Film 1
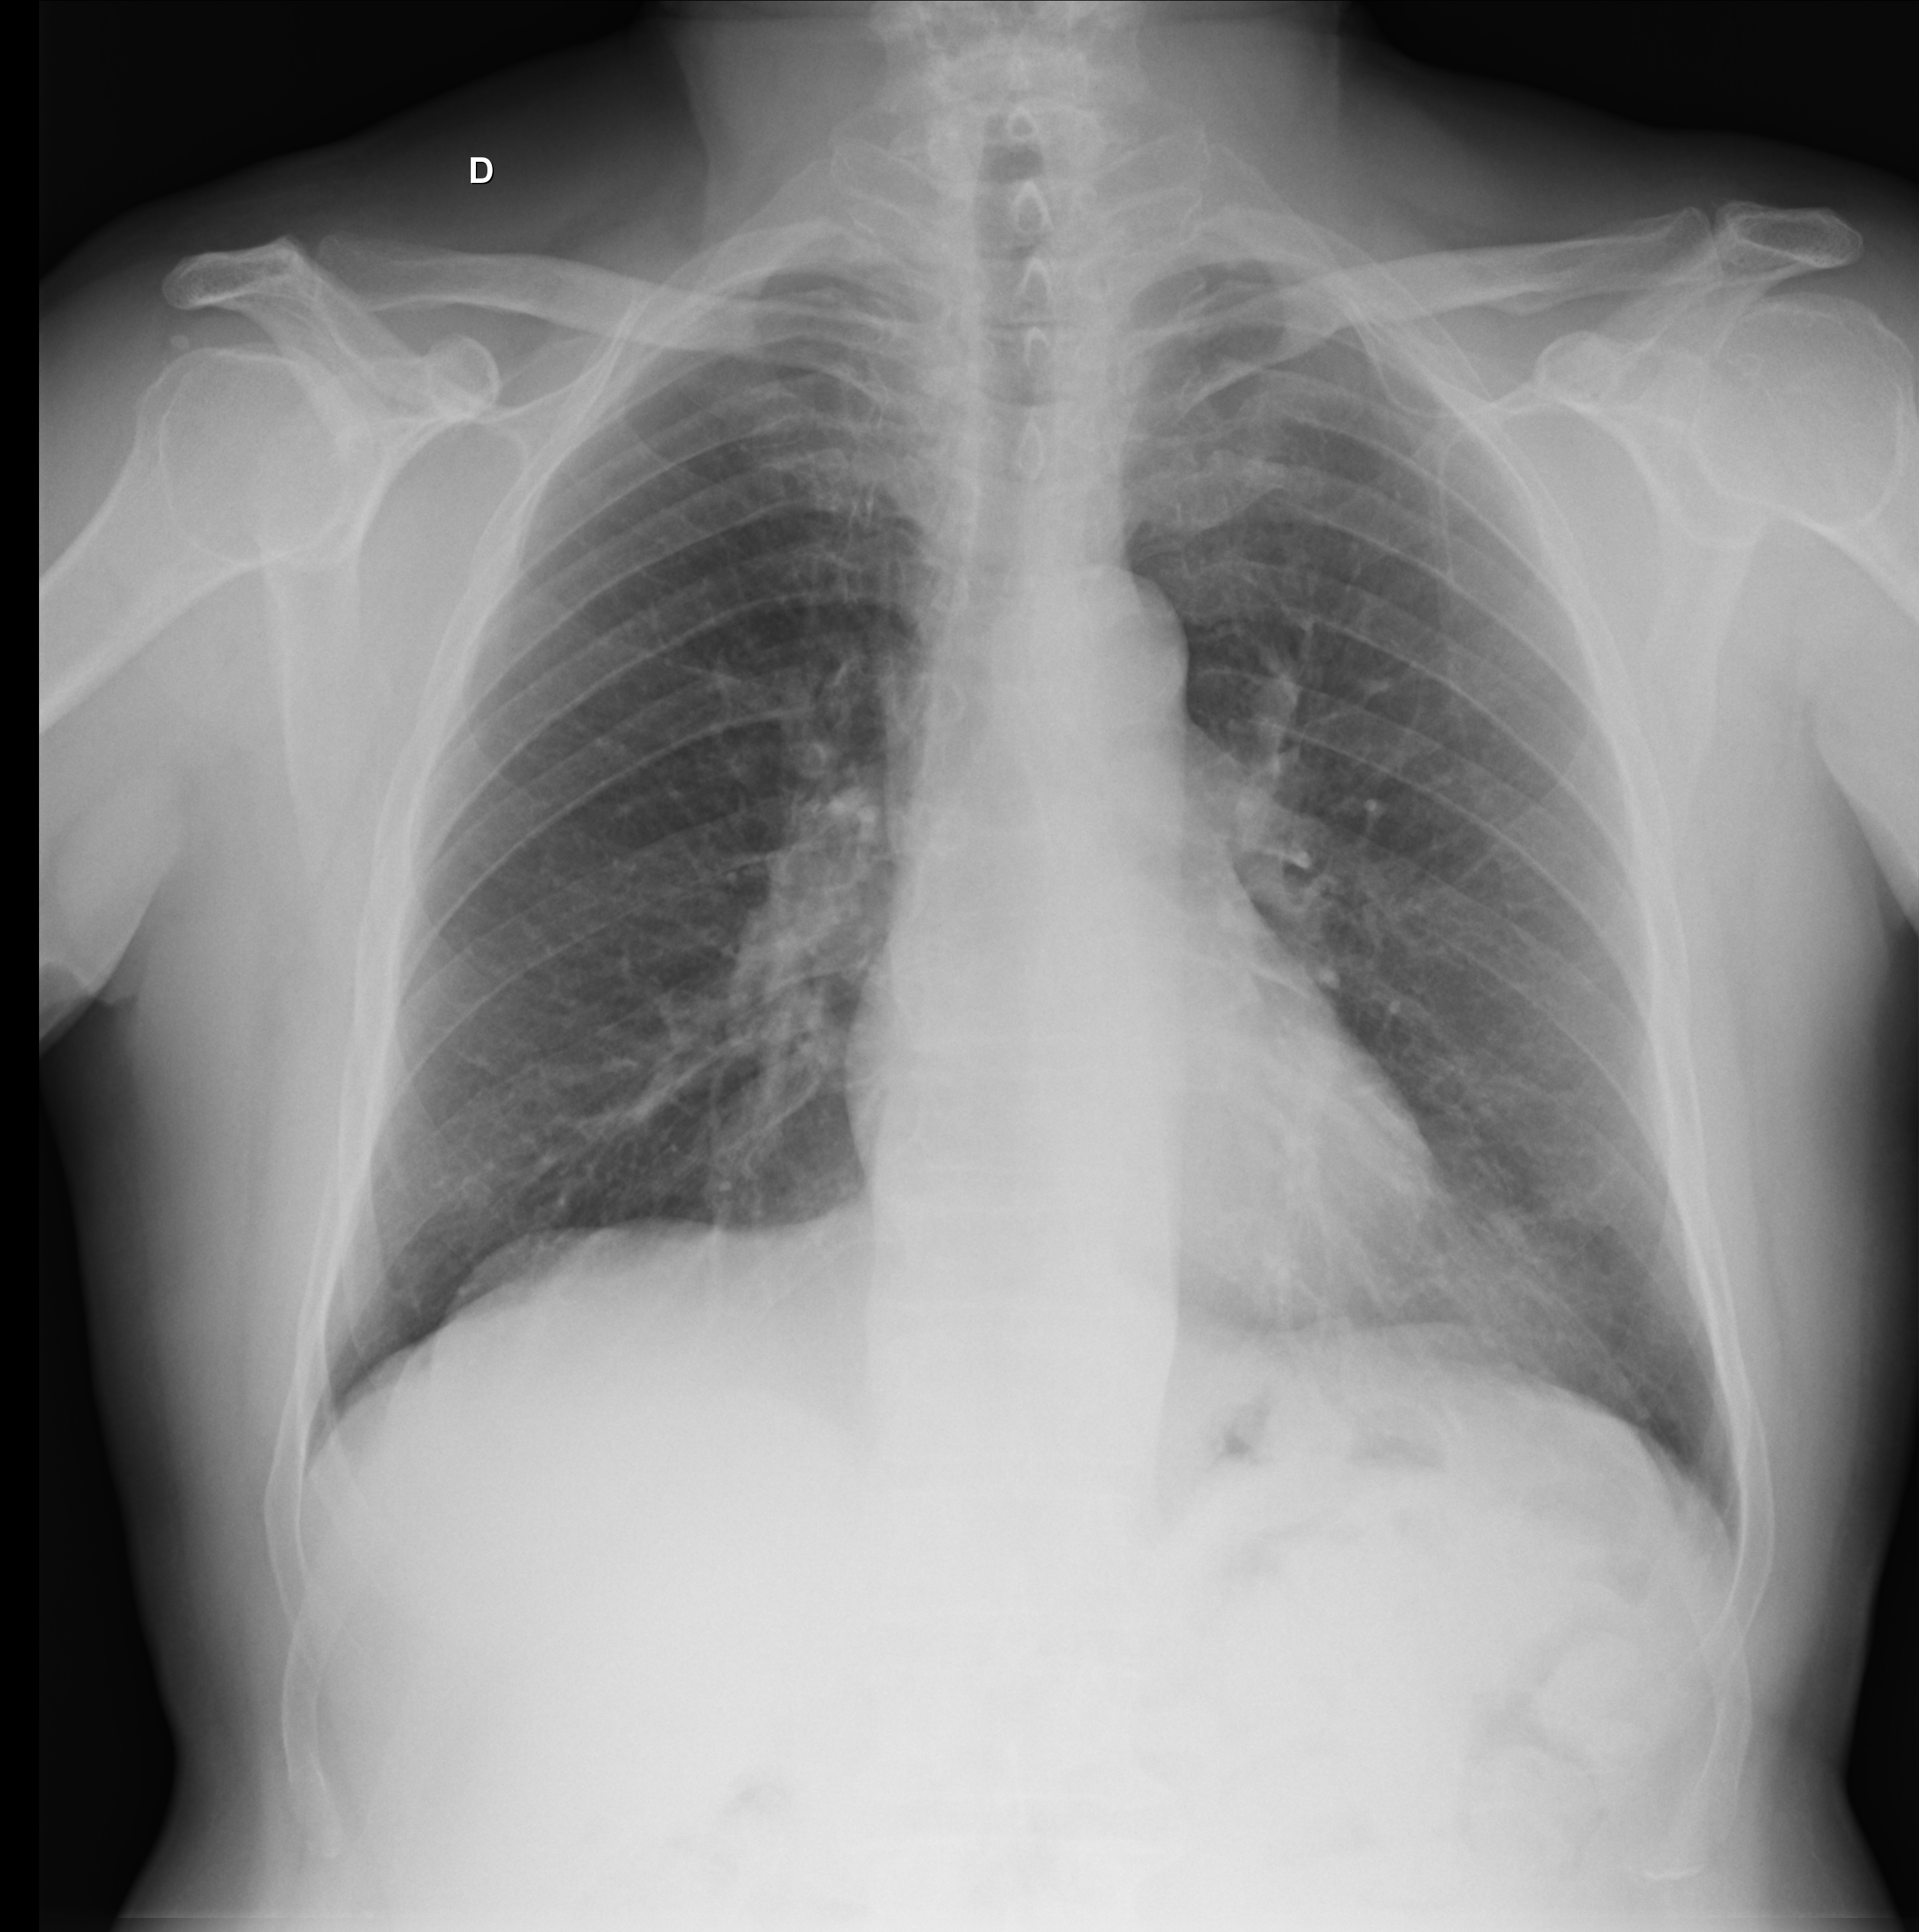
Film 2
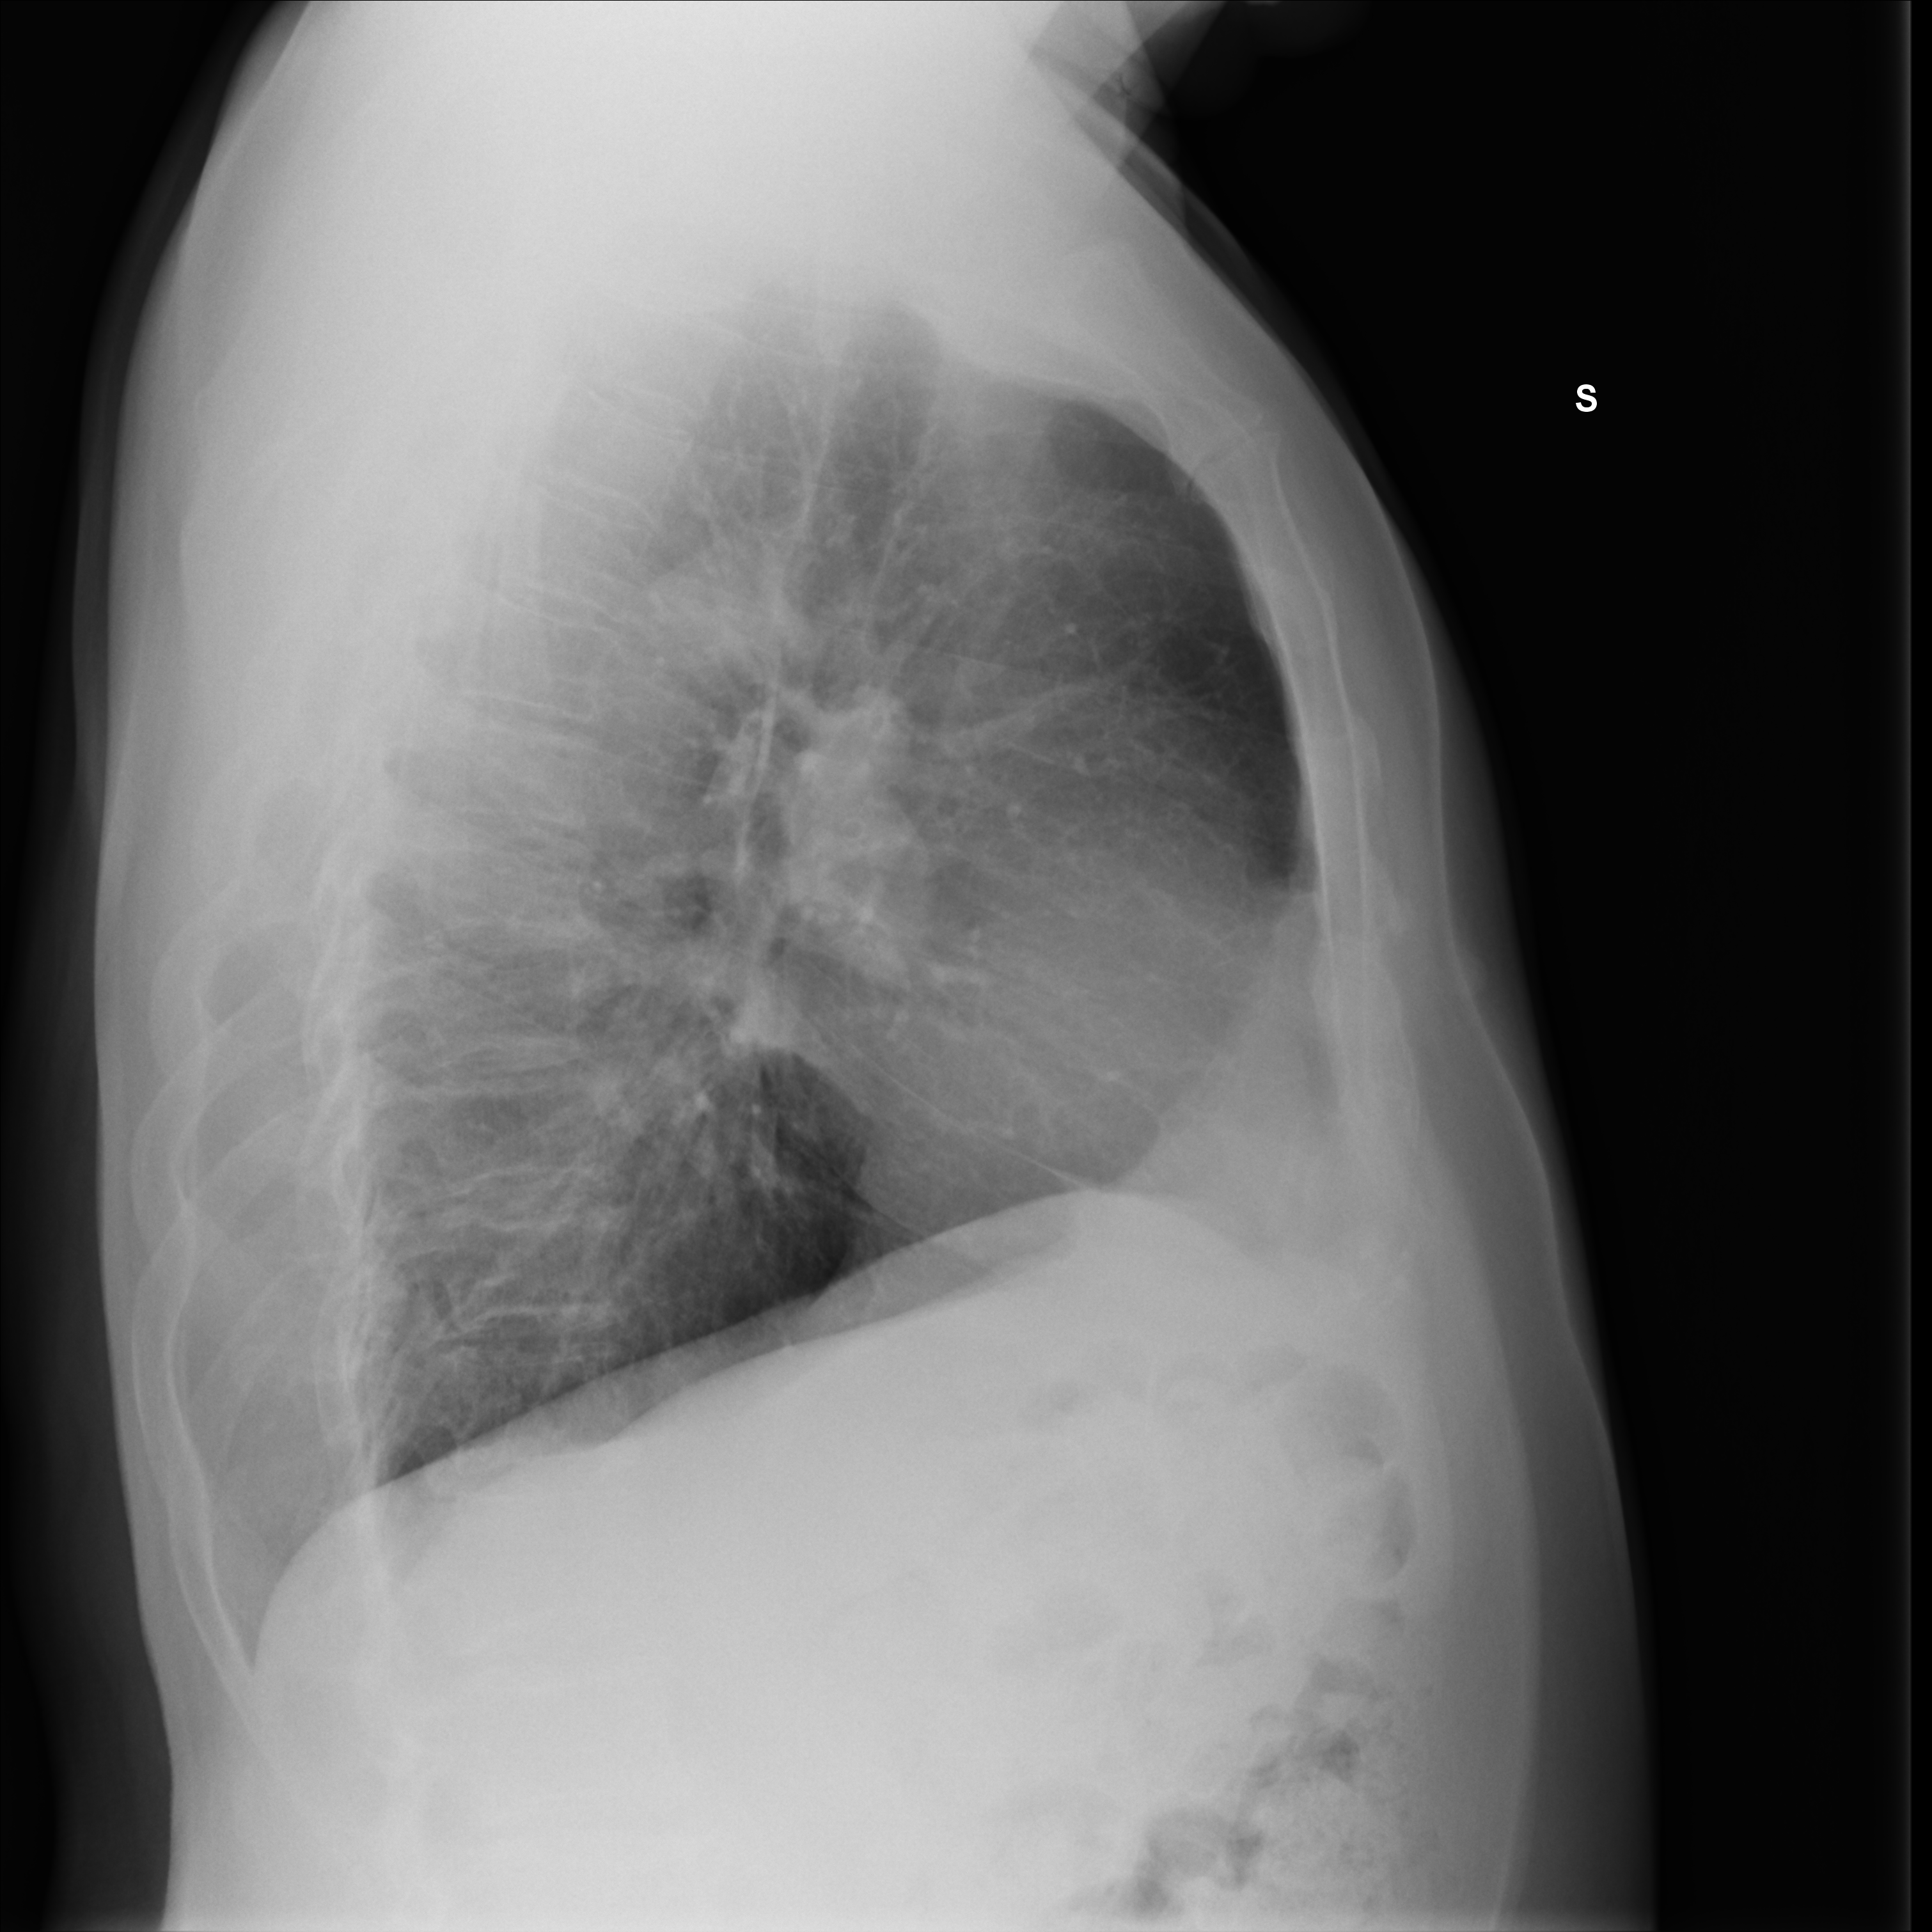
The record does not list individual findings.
Chest X-ray, two images: PA (Film 1), lateral (Film 2).
A nasopharyngeal swab did not detect SARS-CoV-2 in this patient.
No apparent lung abnormality was recorded.